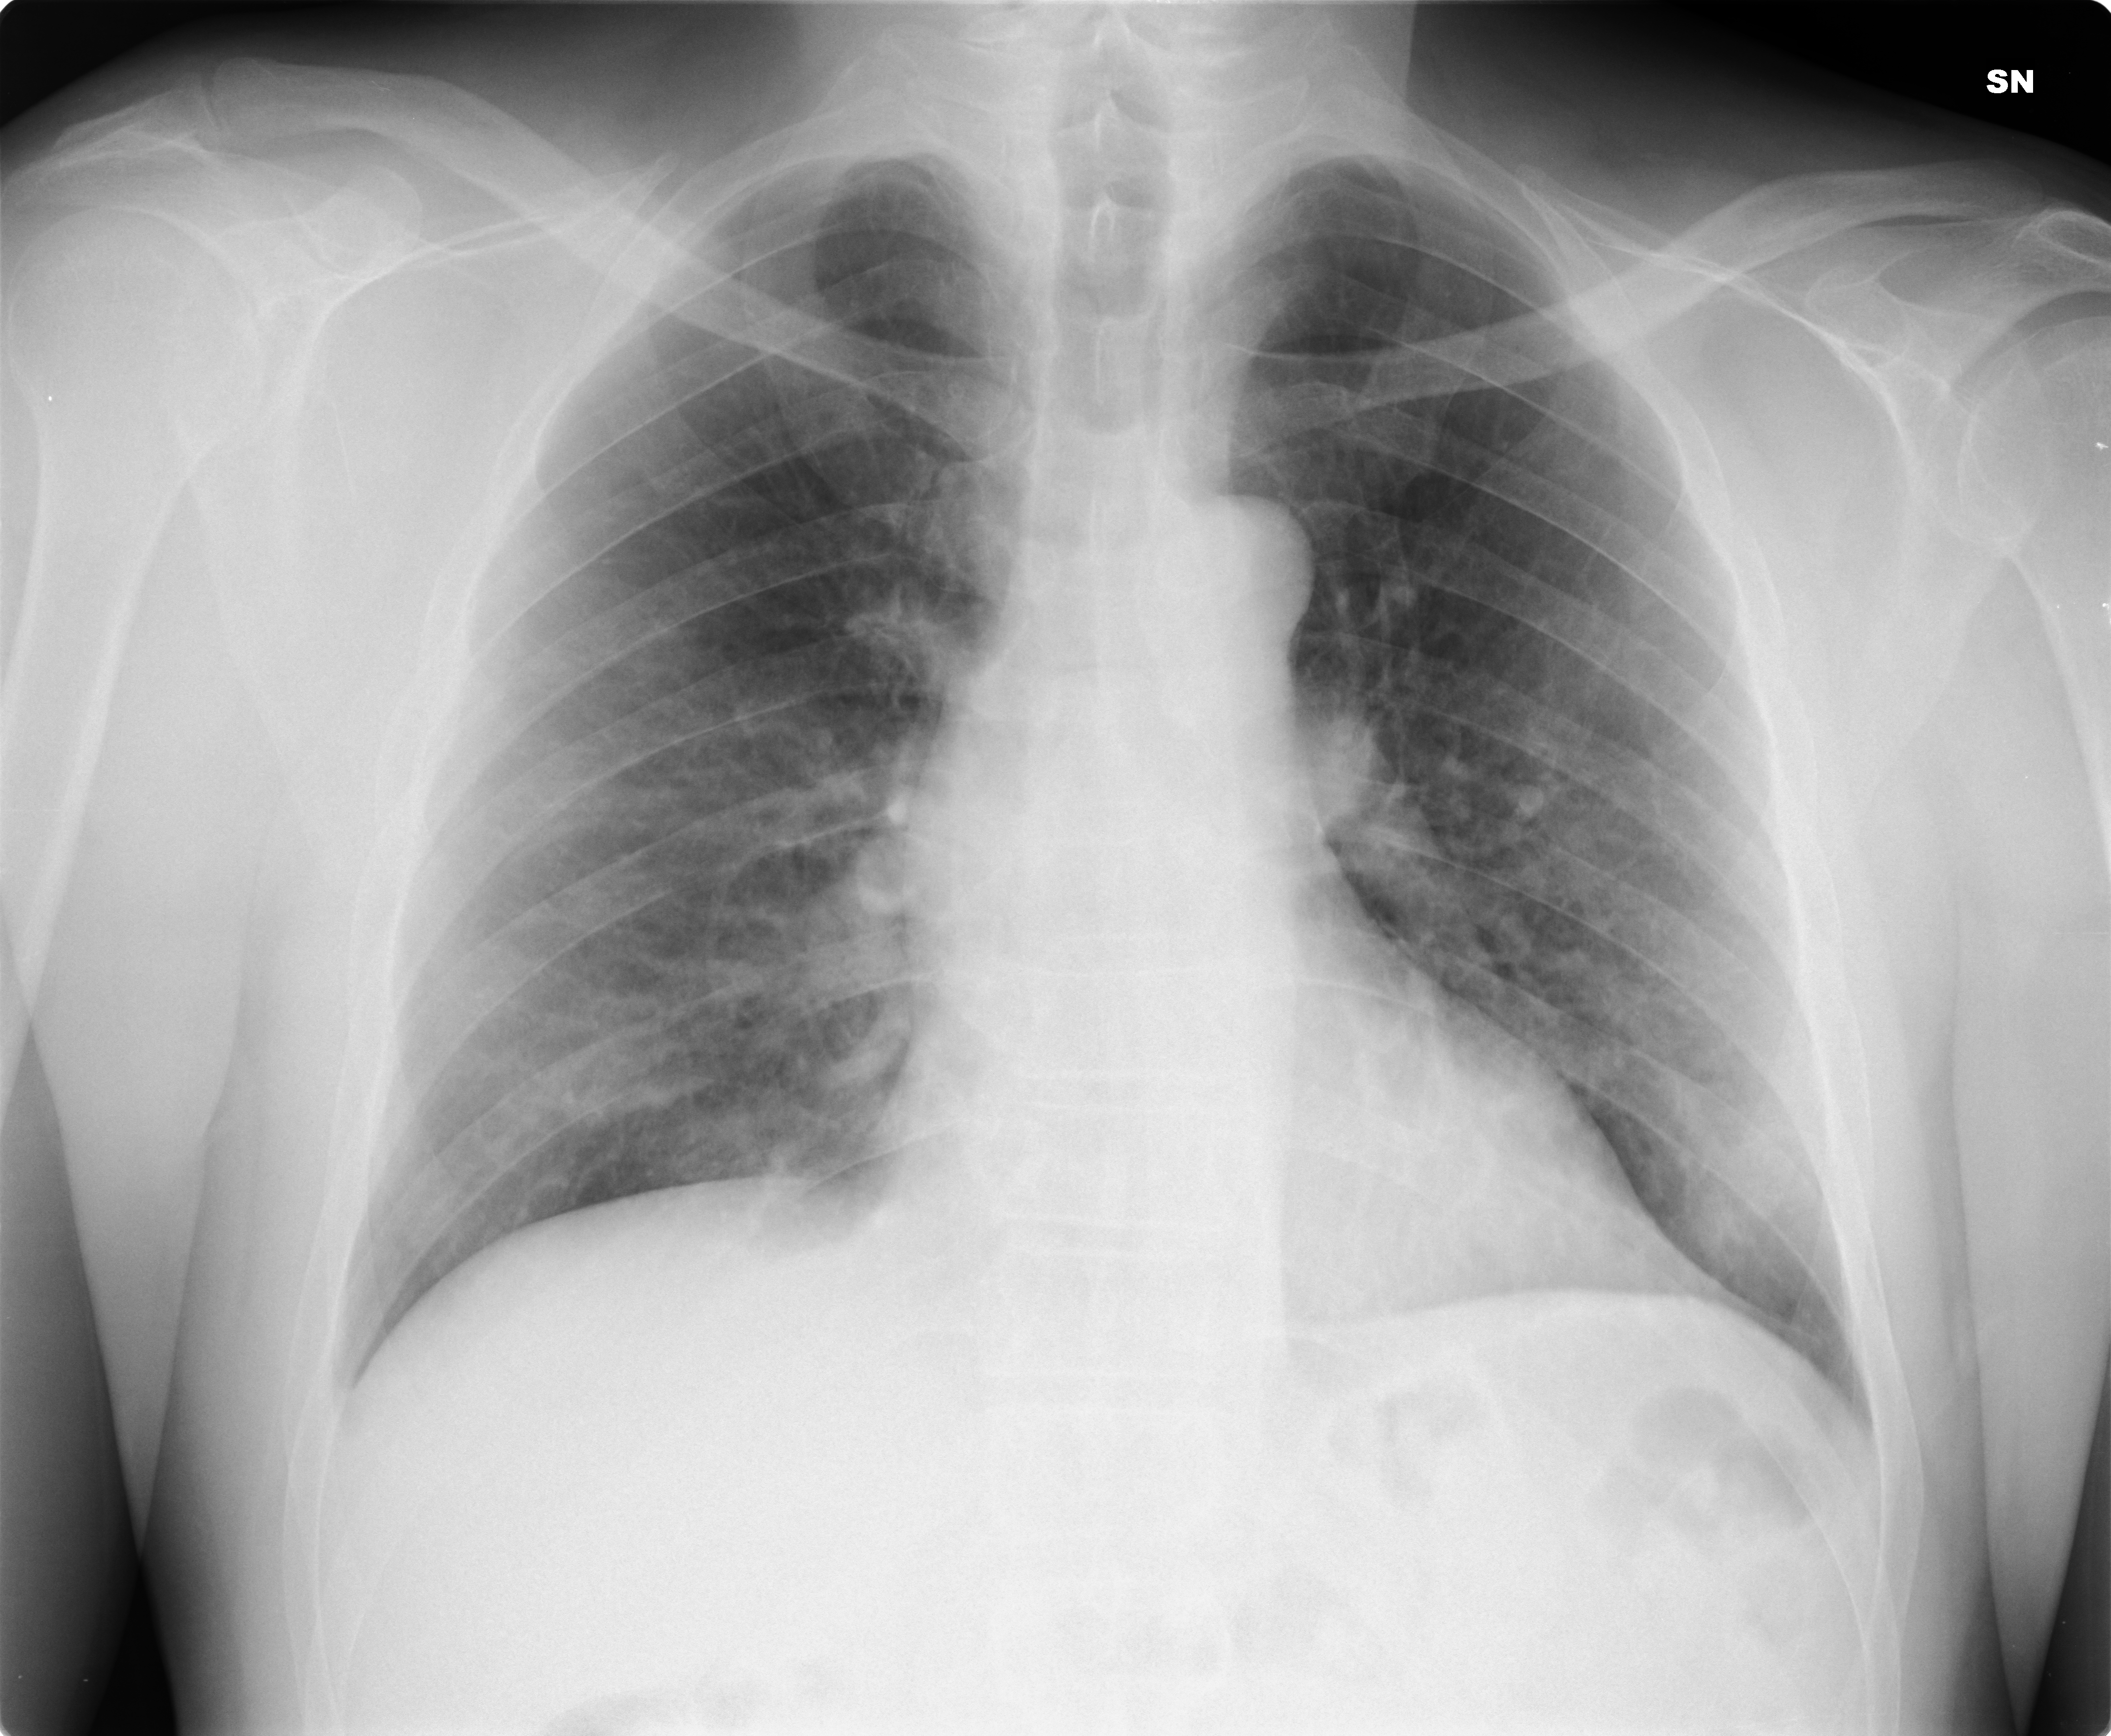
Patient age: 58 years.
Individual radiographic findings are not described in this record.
Study: CXR
Patient sex: male
SARS-CoV-2 swab result: positive
Radiologists' label: radiological finding recorded